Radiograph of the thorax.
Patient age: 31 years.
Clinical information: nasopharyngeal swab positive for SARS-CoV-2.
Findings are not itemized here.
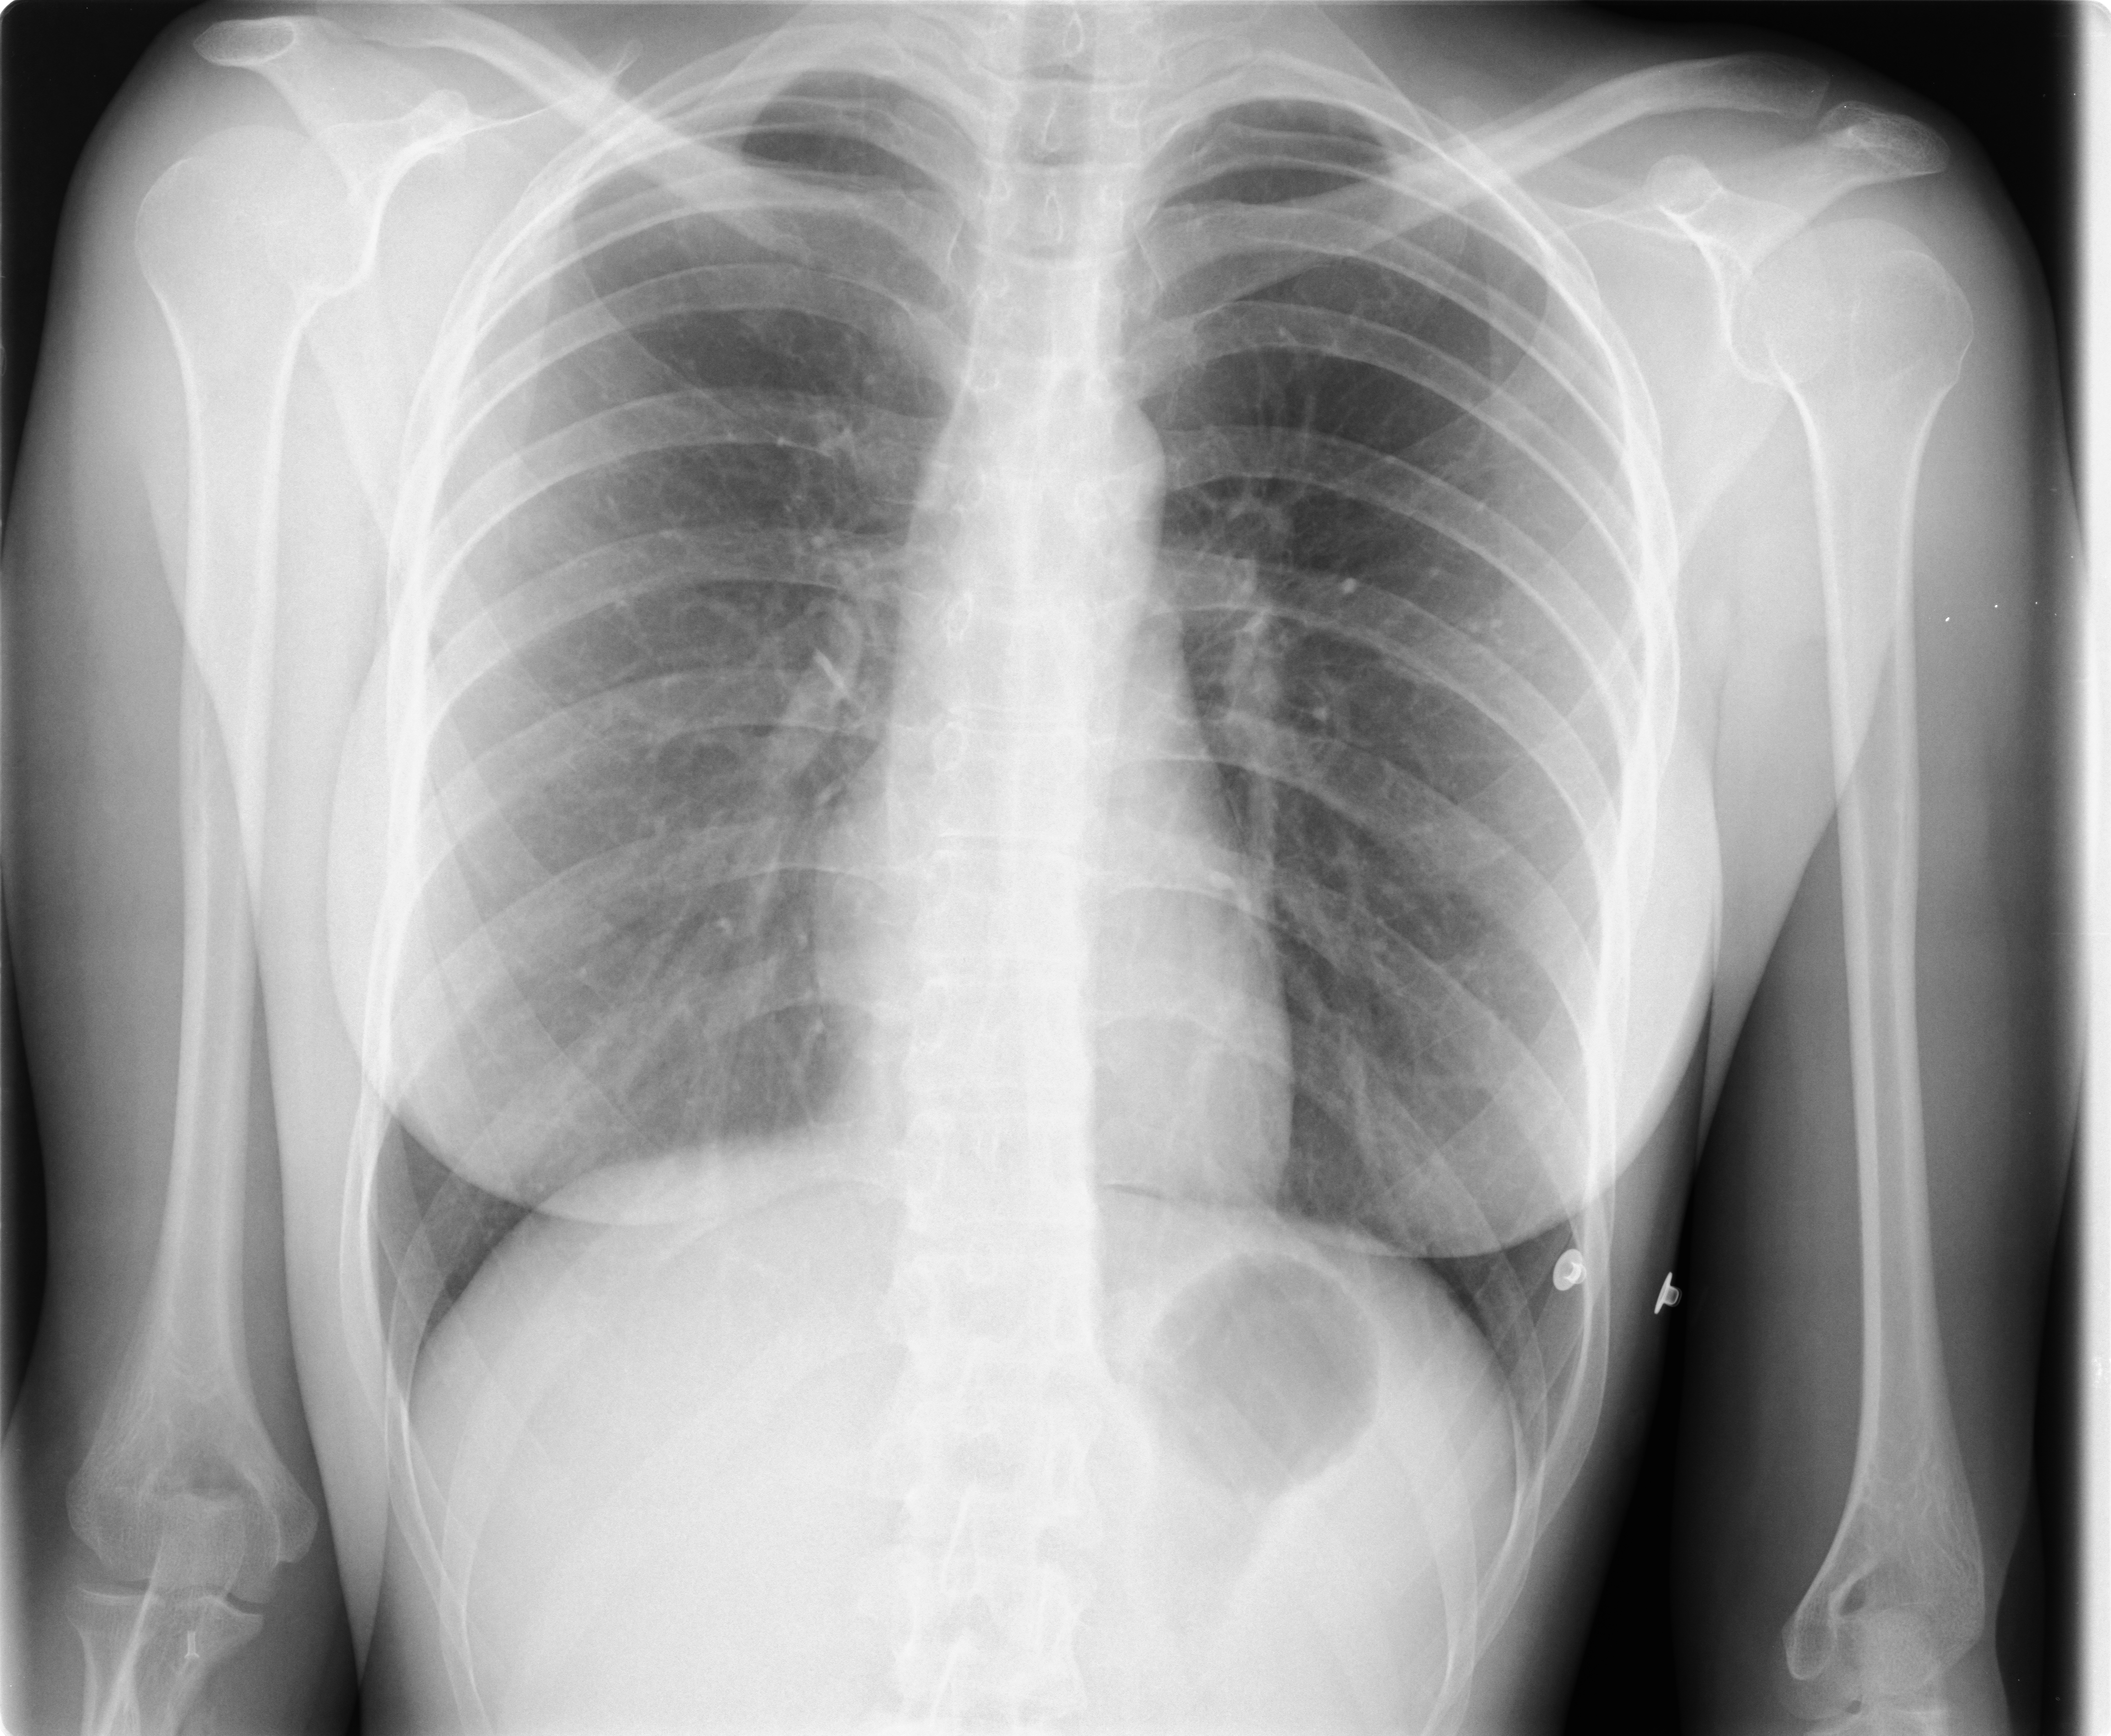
Sex: female
Radiologist review: no apparent lung pathology